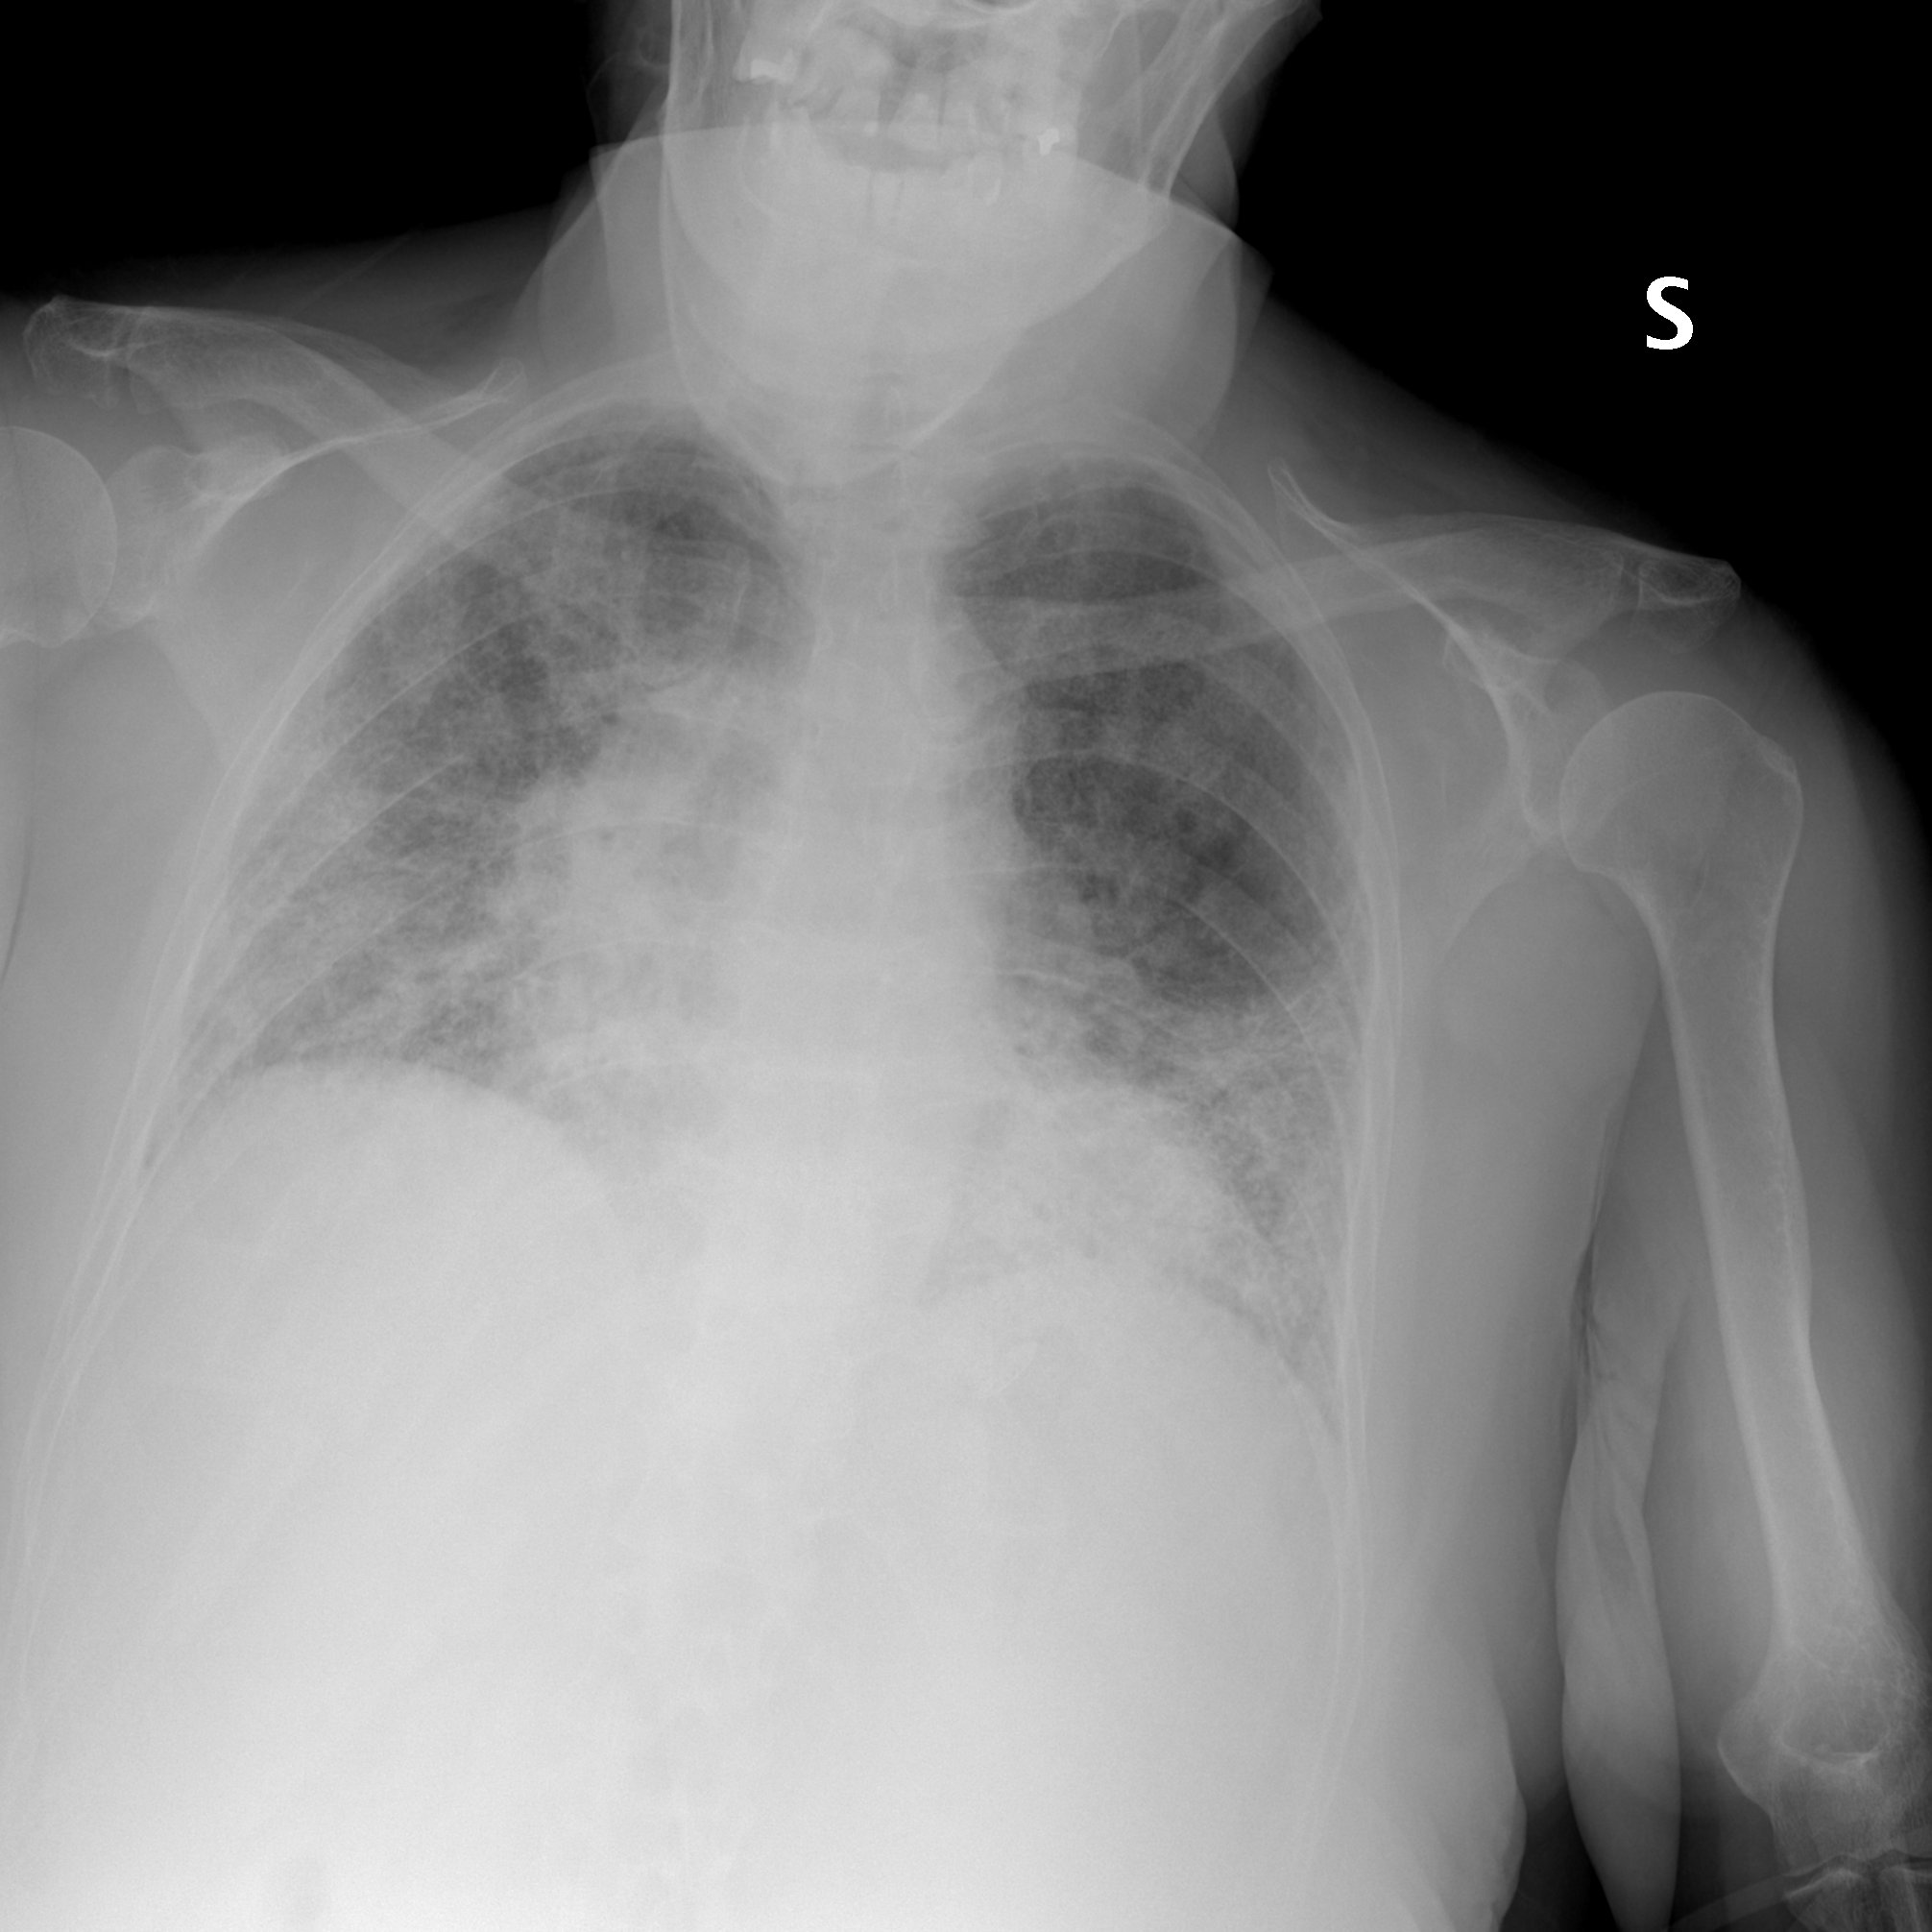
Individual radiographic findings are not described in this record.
{
  "exam": "chest X-ray",
  "projection": "anteroposterior (AP)",
  "covid19_swab": "positive"
}